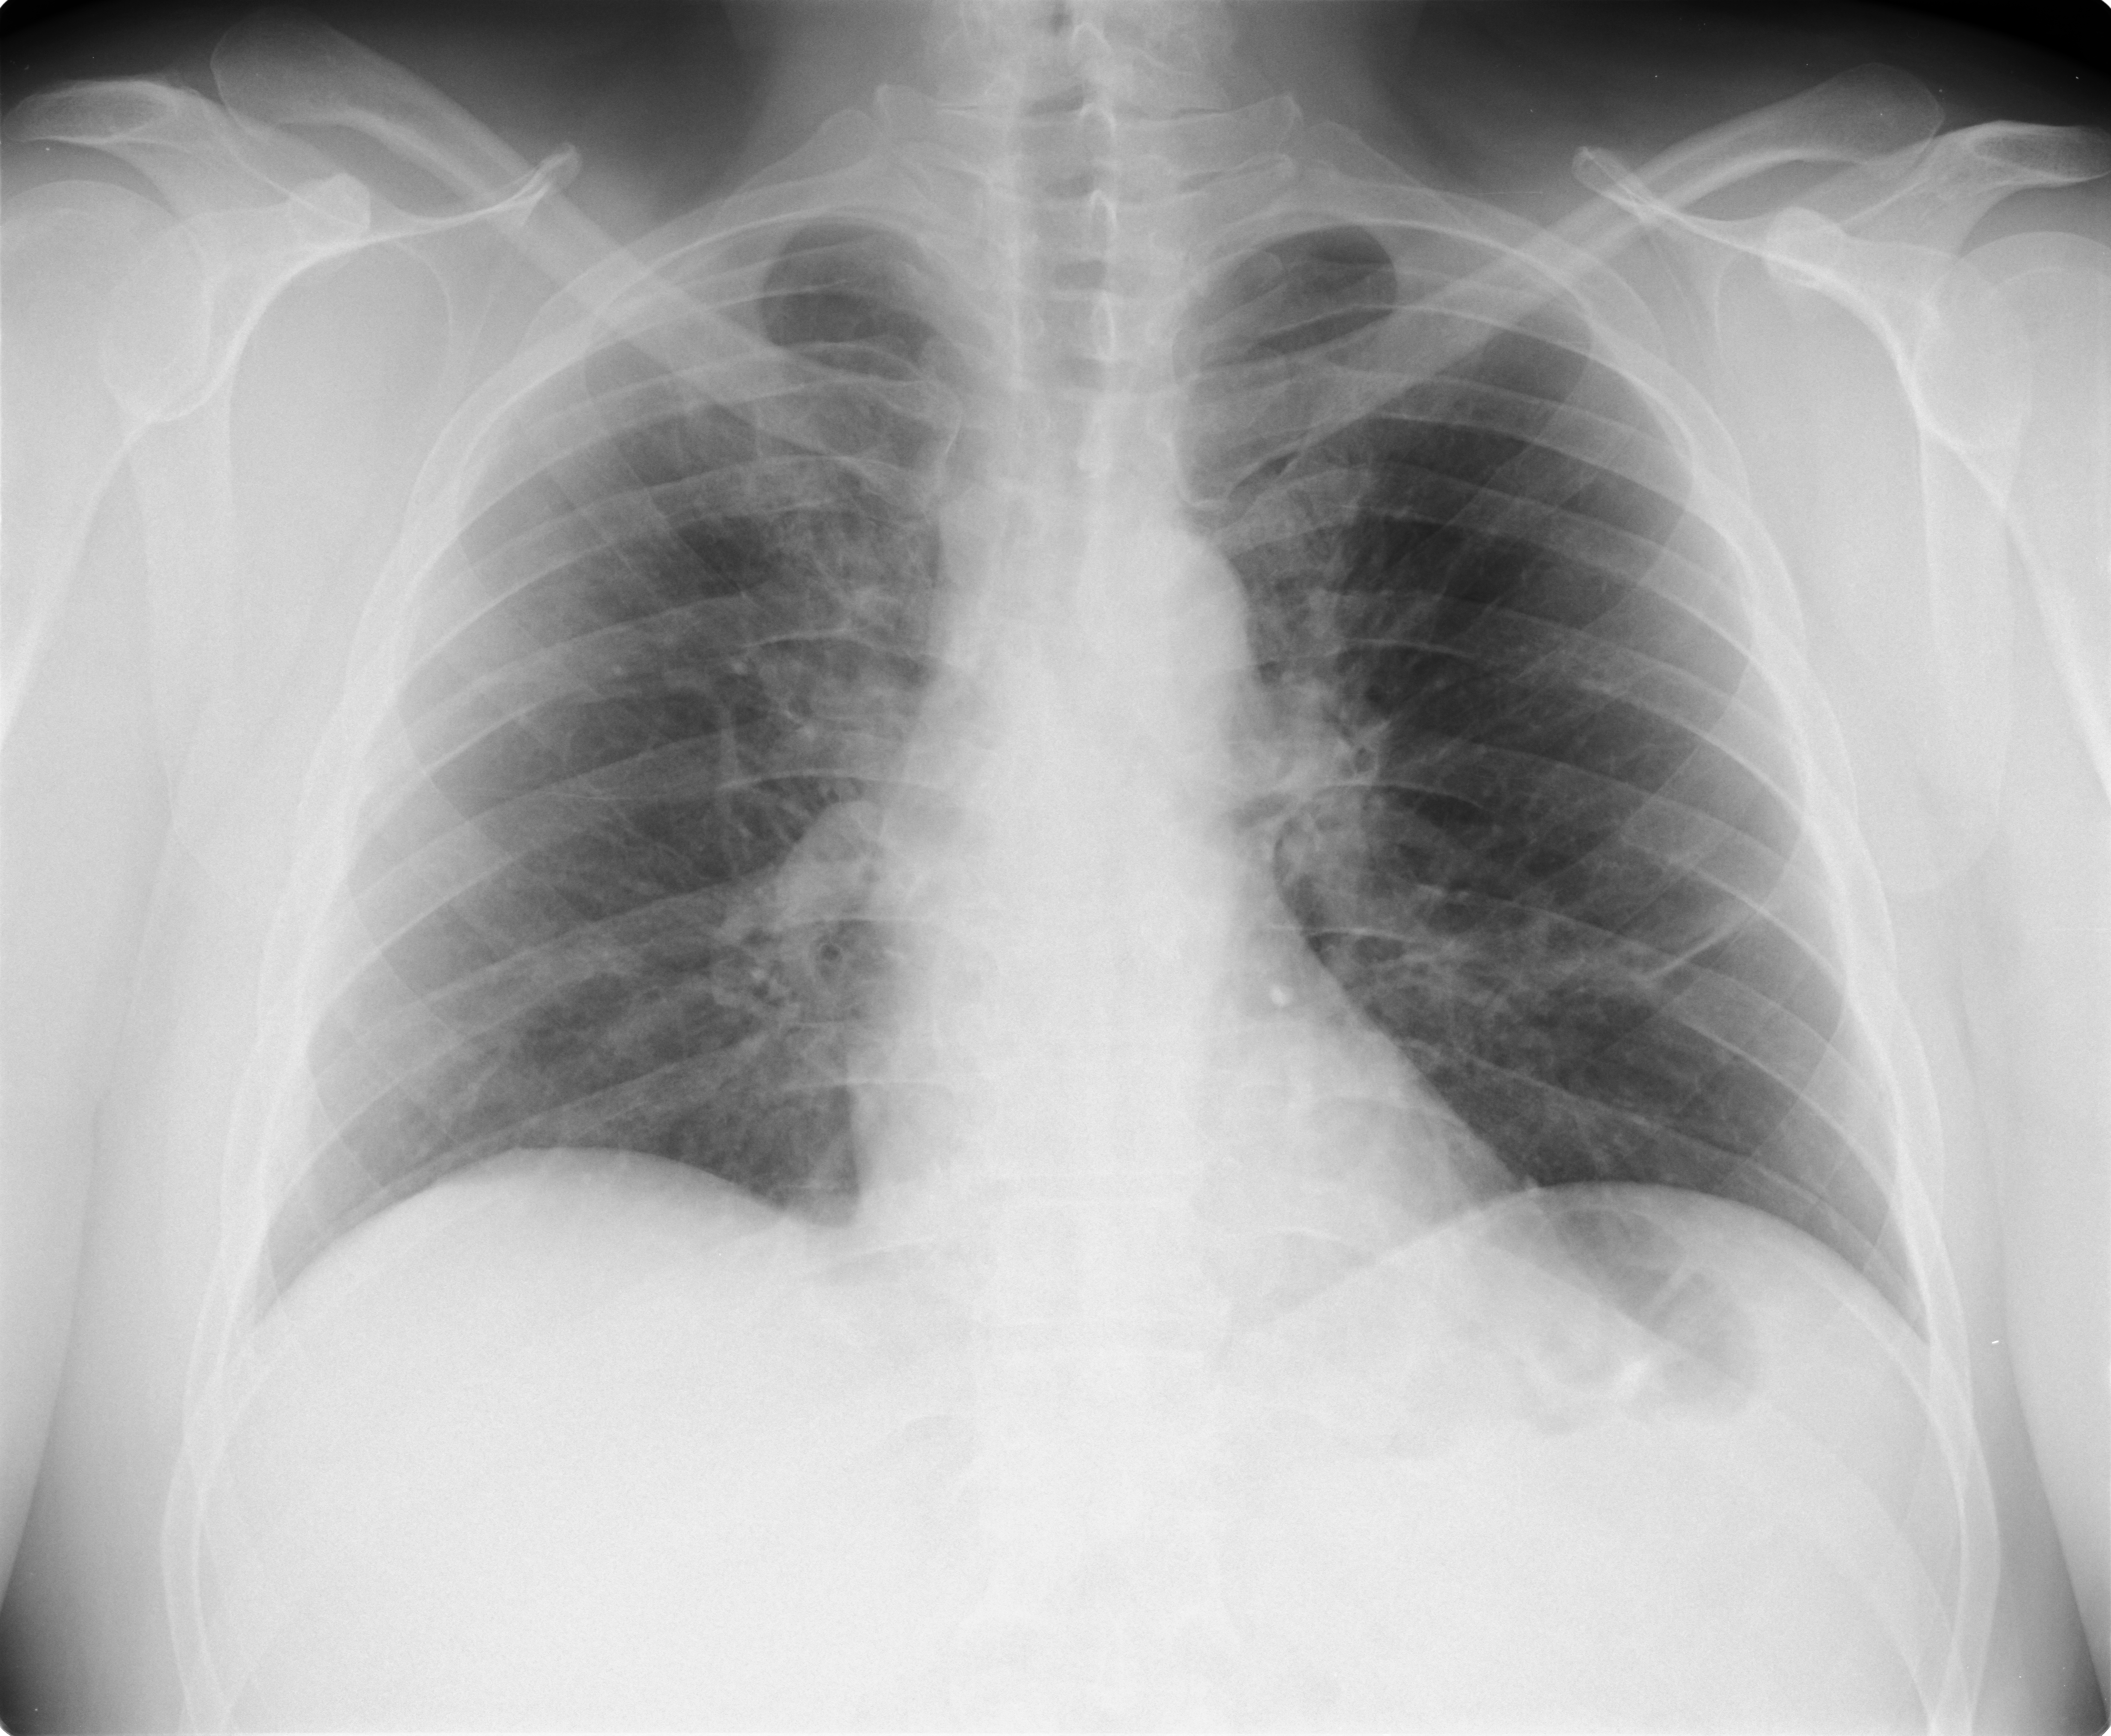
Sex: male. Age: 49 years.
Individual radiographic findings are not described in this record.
Examination: chest radiograph.
Radiologists recorded no apparent lung abnormality.
The nasopharyngeal swab was positive for SARS-CoV-2.